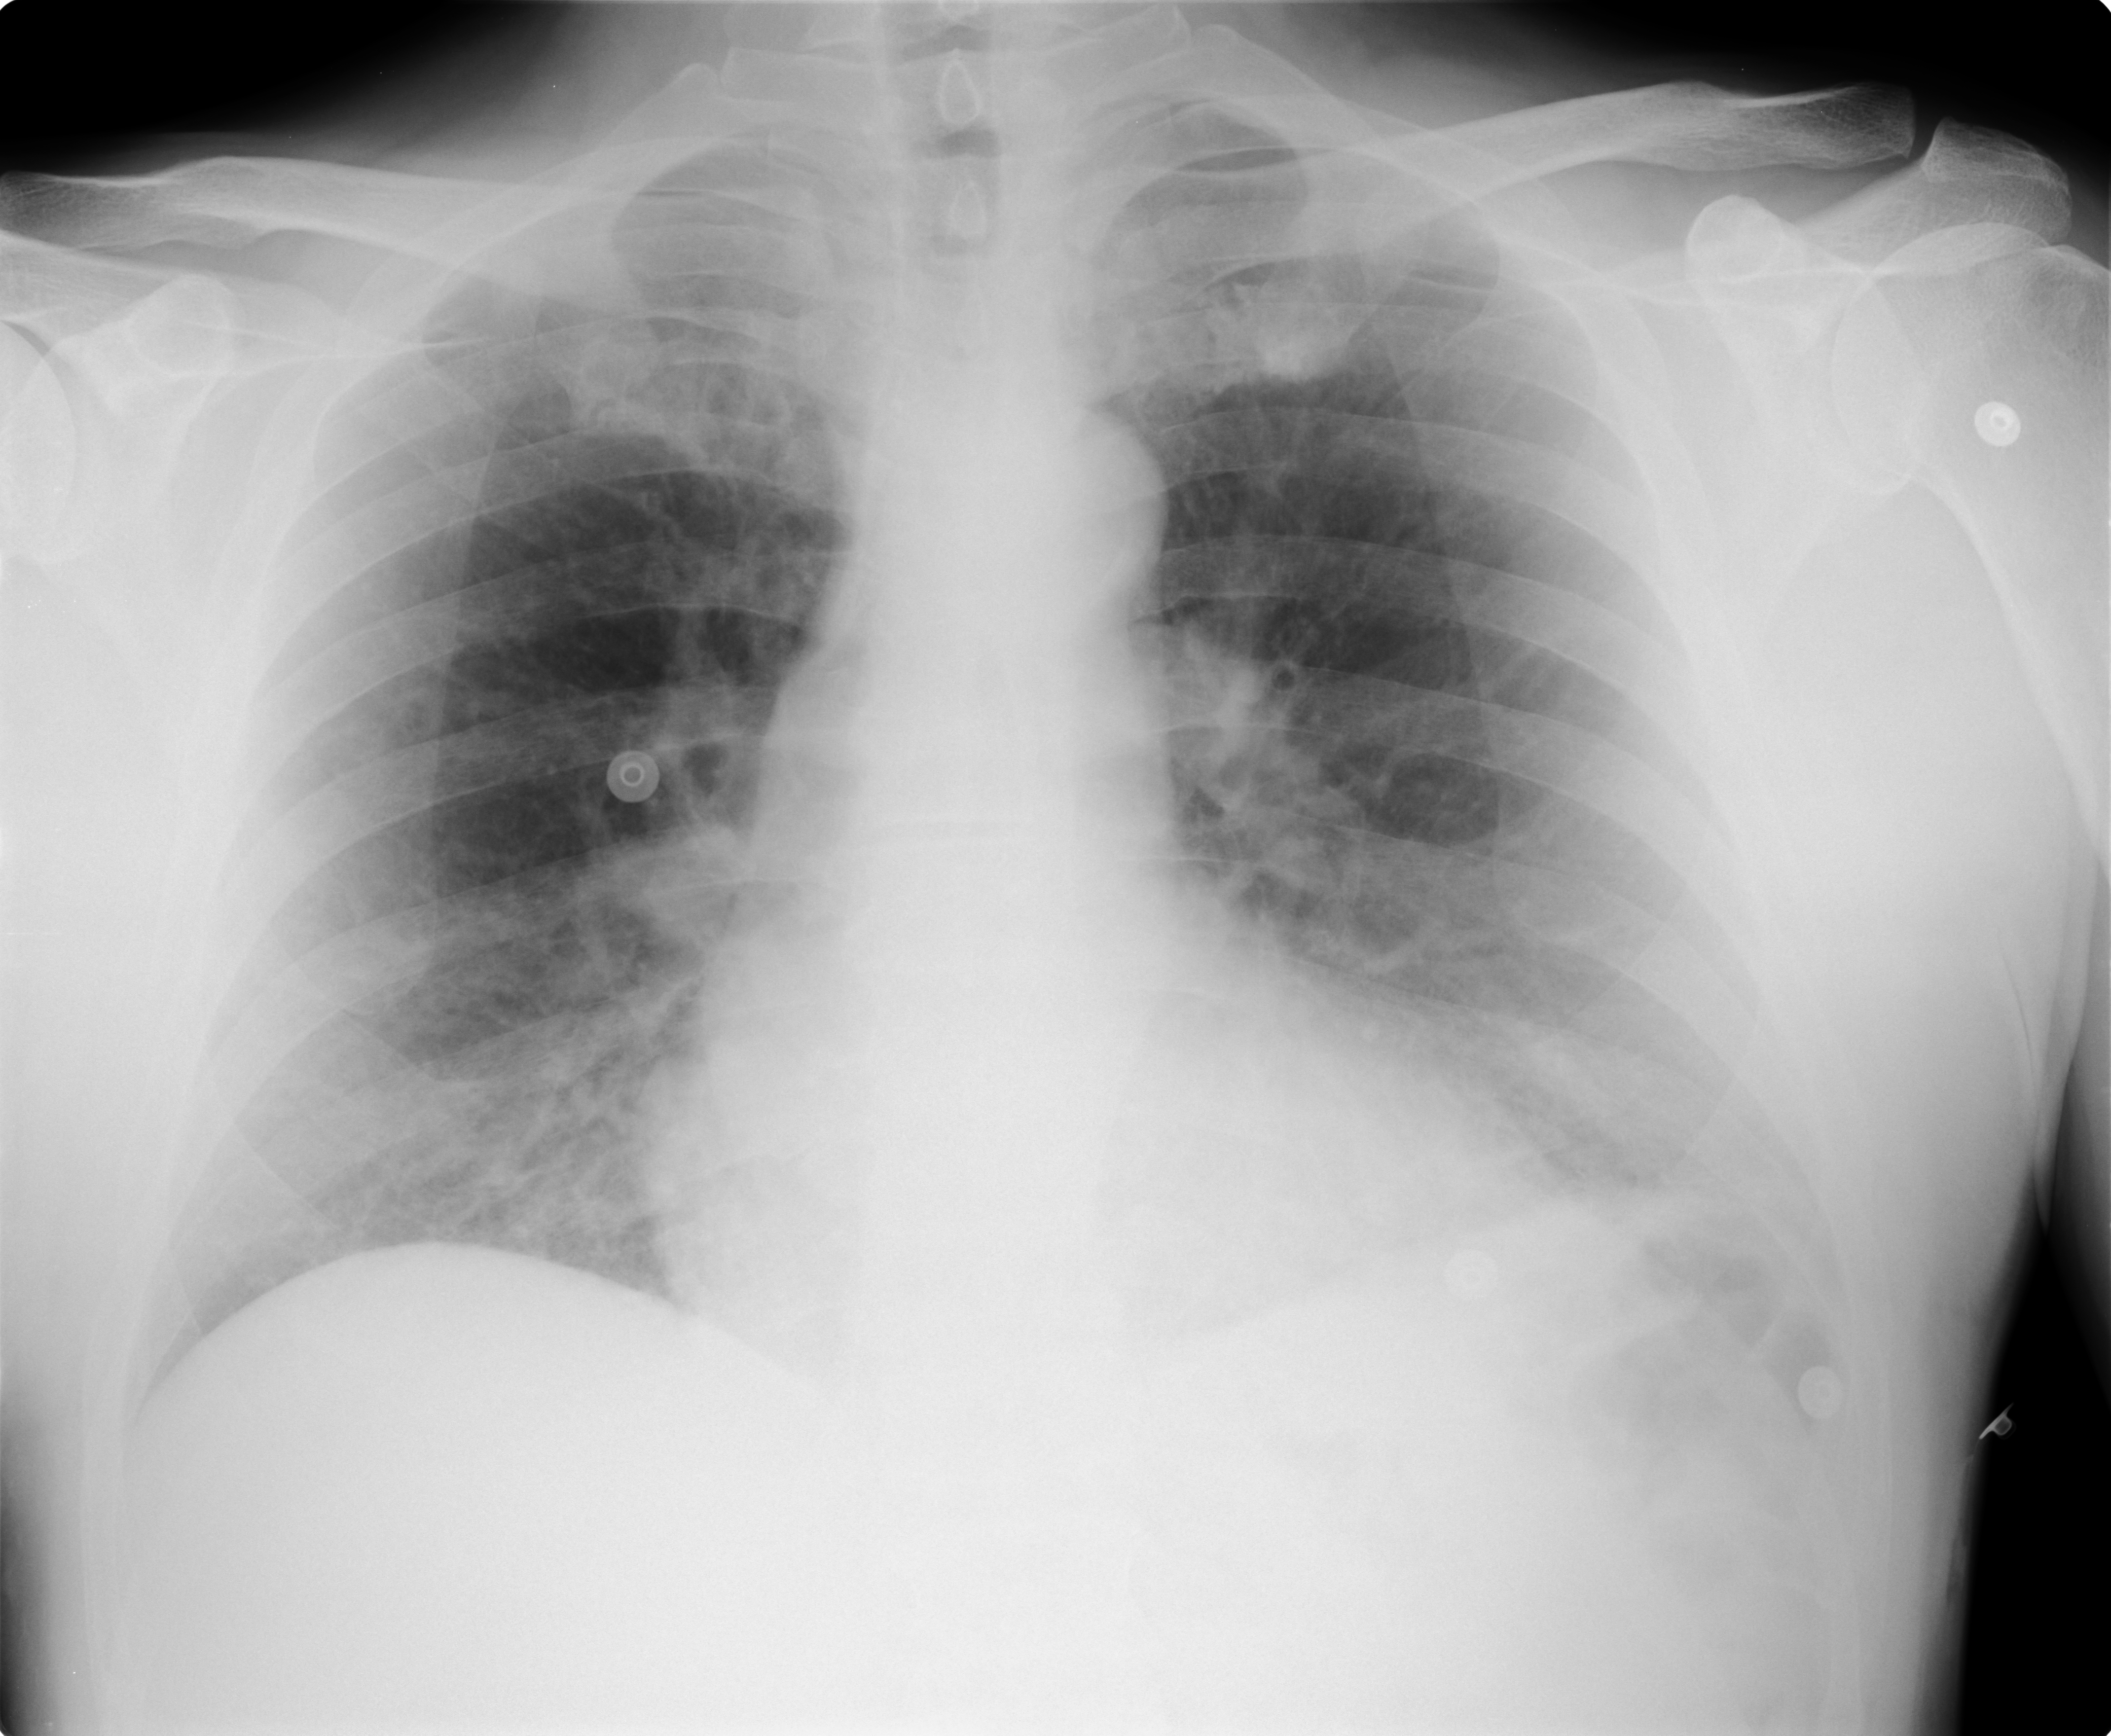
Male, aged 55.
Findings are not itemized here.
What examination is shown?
Chest radiograph.
The patient tested negative for COVID-19 on a nasopharyngeal swab.
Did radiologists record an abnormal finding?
Yes. A radiological abnormality was recorded on review by radiologists.